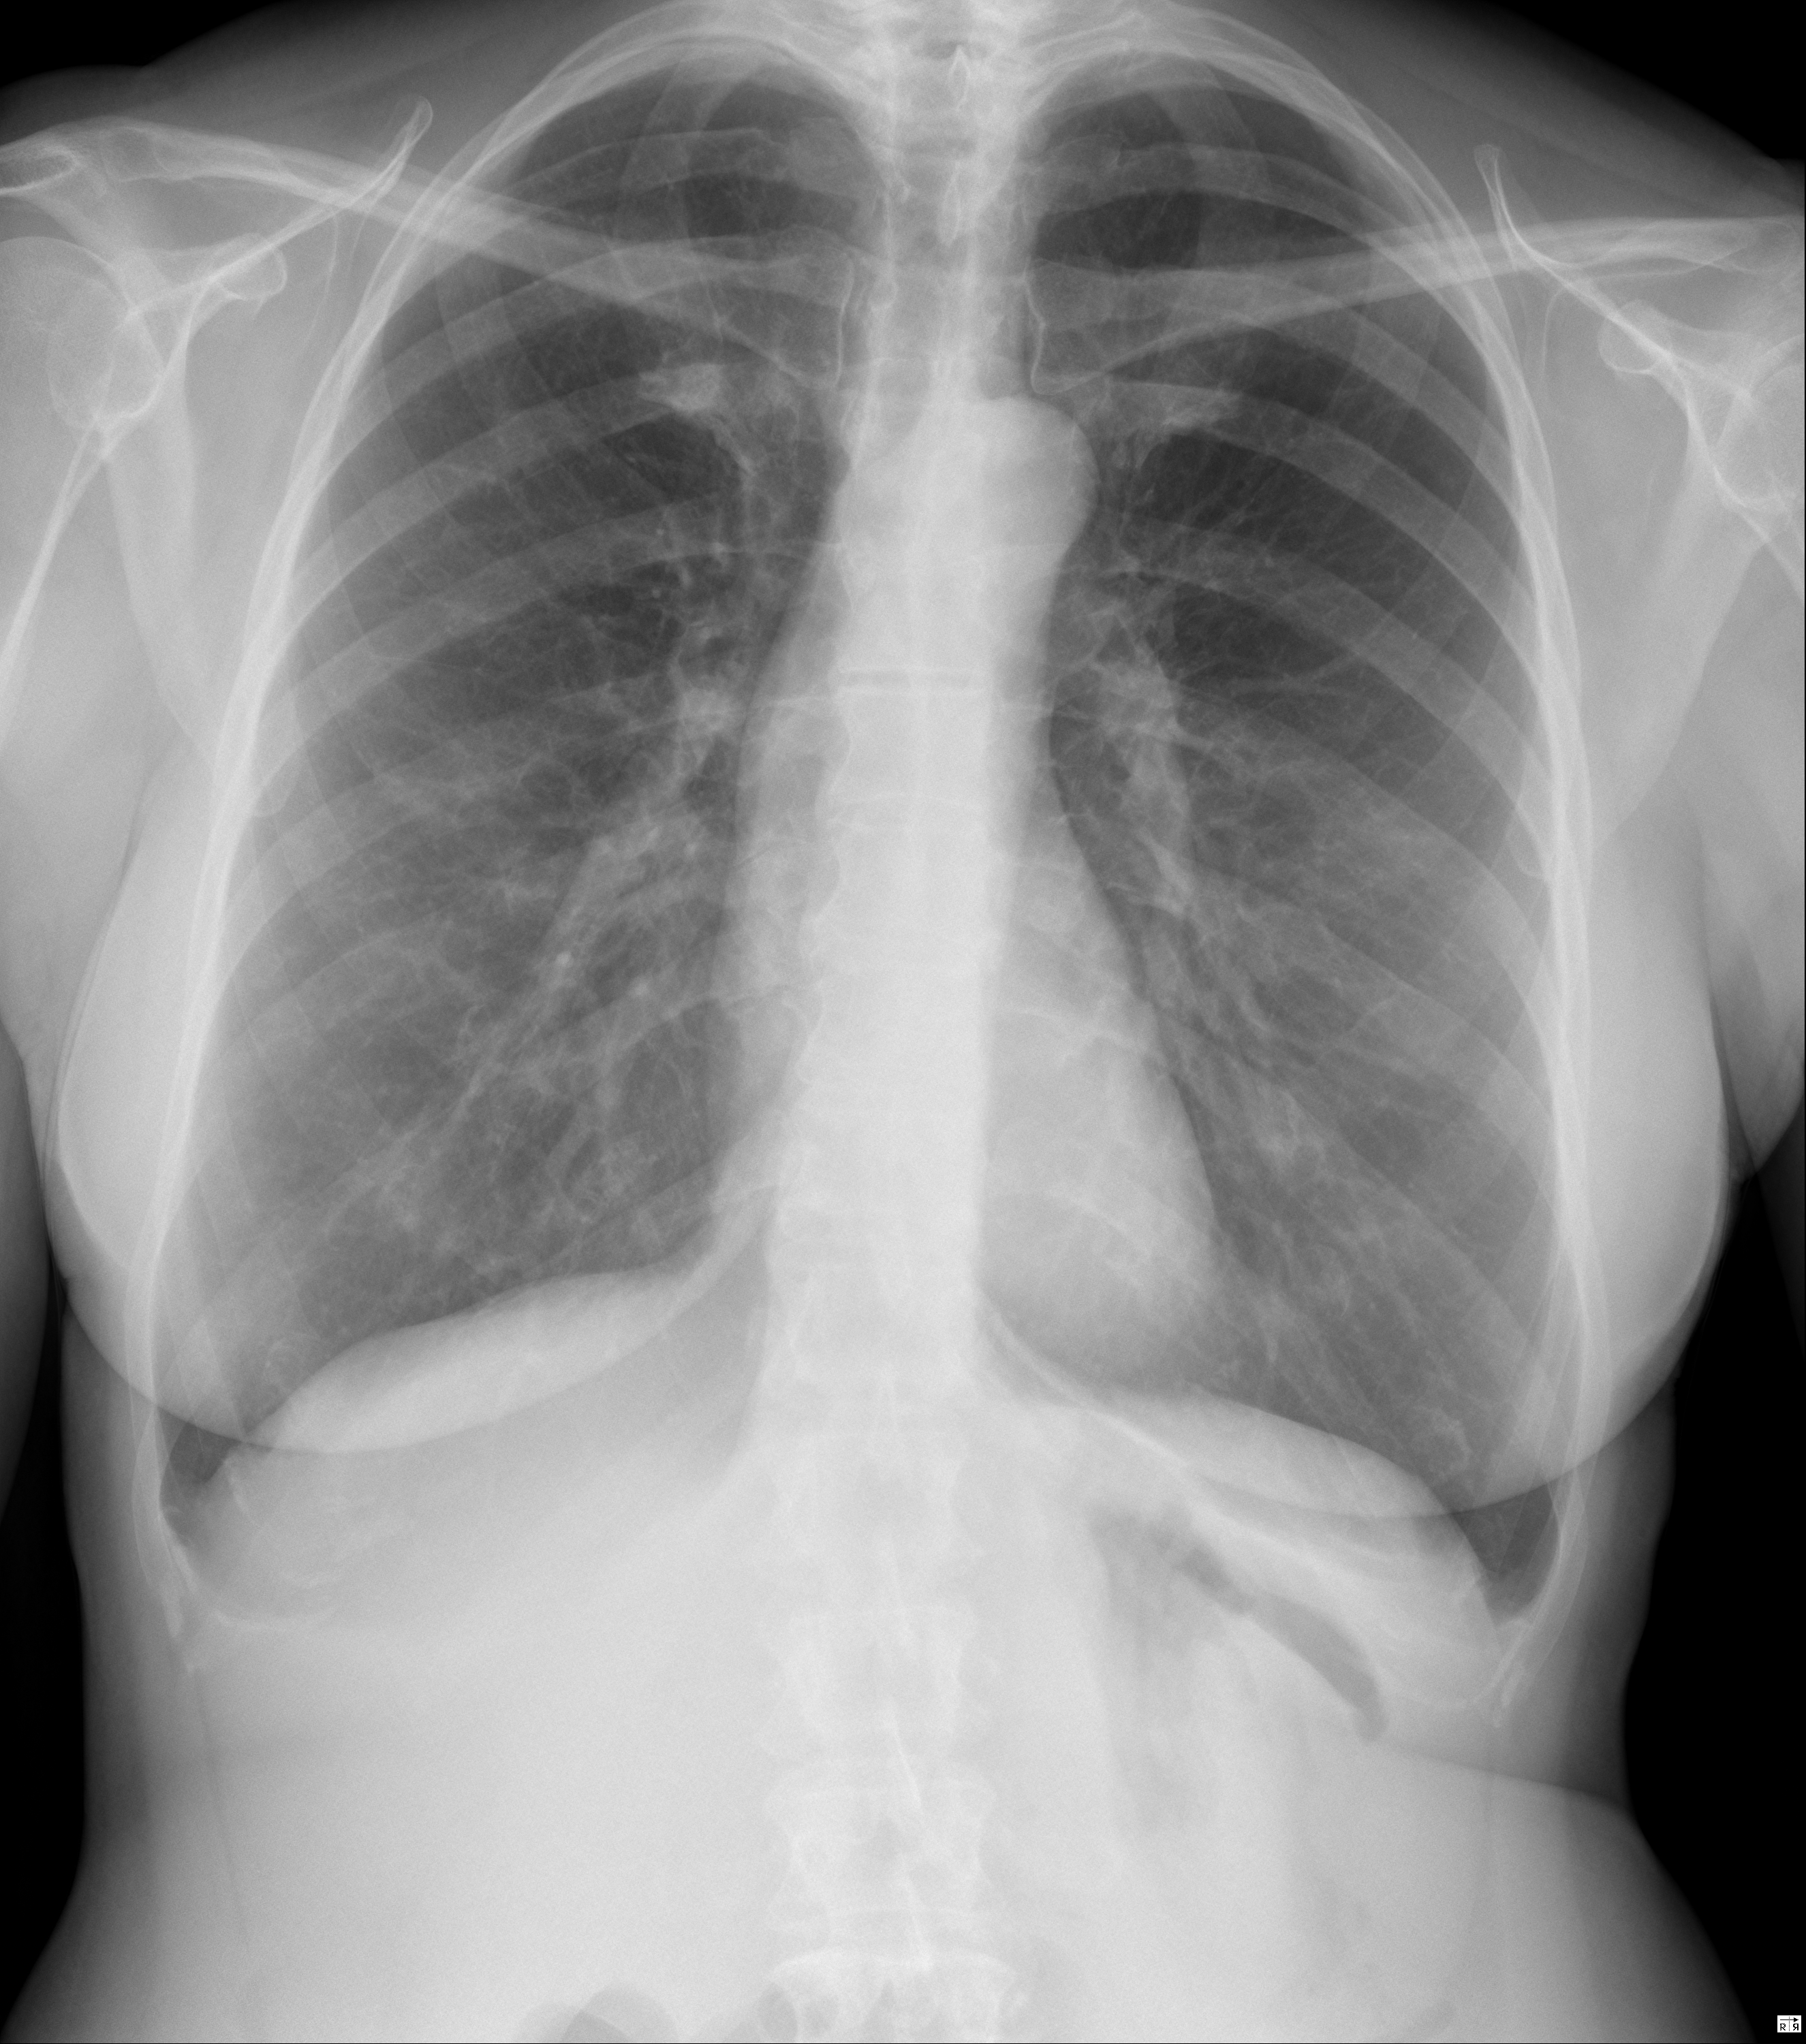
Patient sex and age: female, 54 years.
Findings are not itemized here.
Examination: chest radiograph, single PA (posteroanterior) view.
A nasopharyngeal swab did not detect SARS-CoV-2 in this patient.